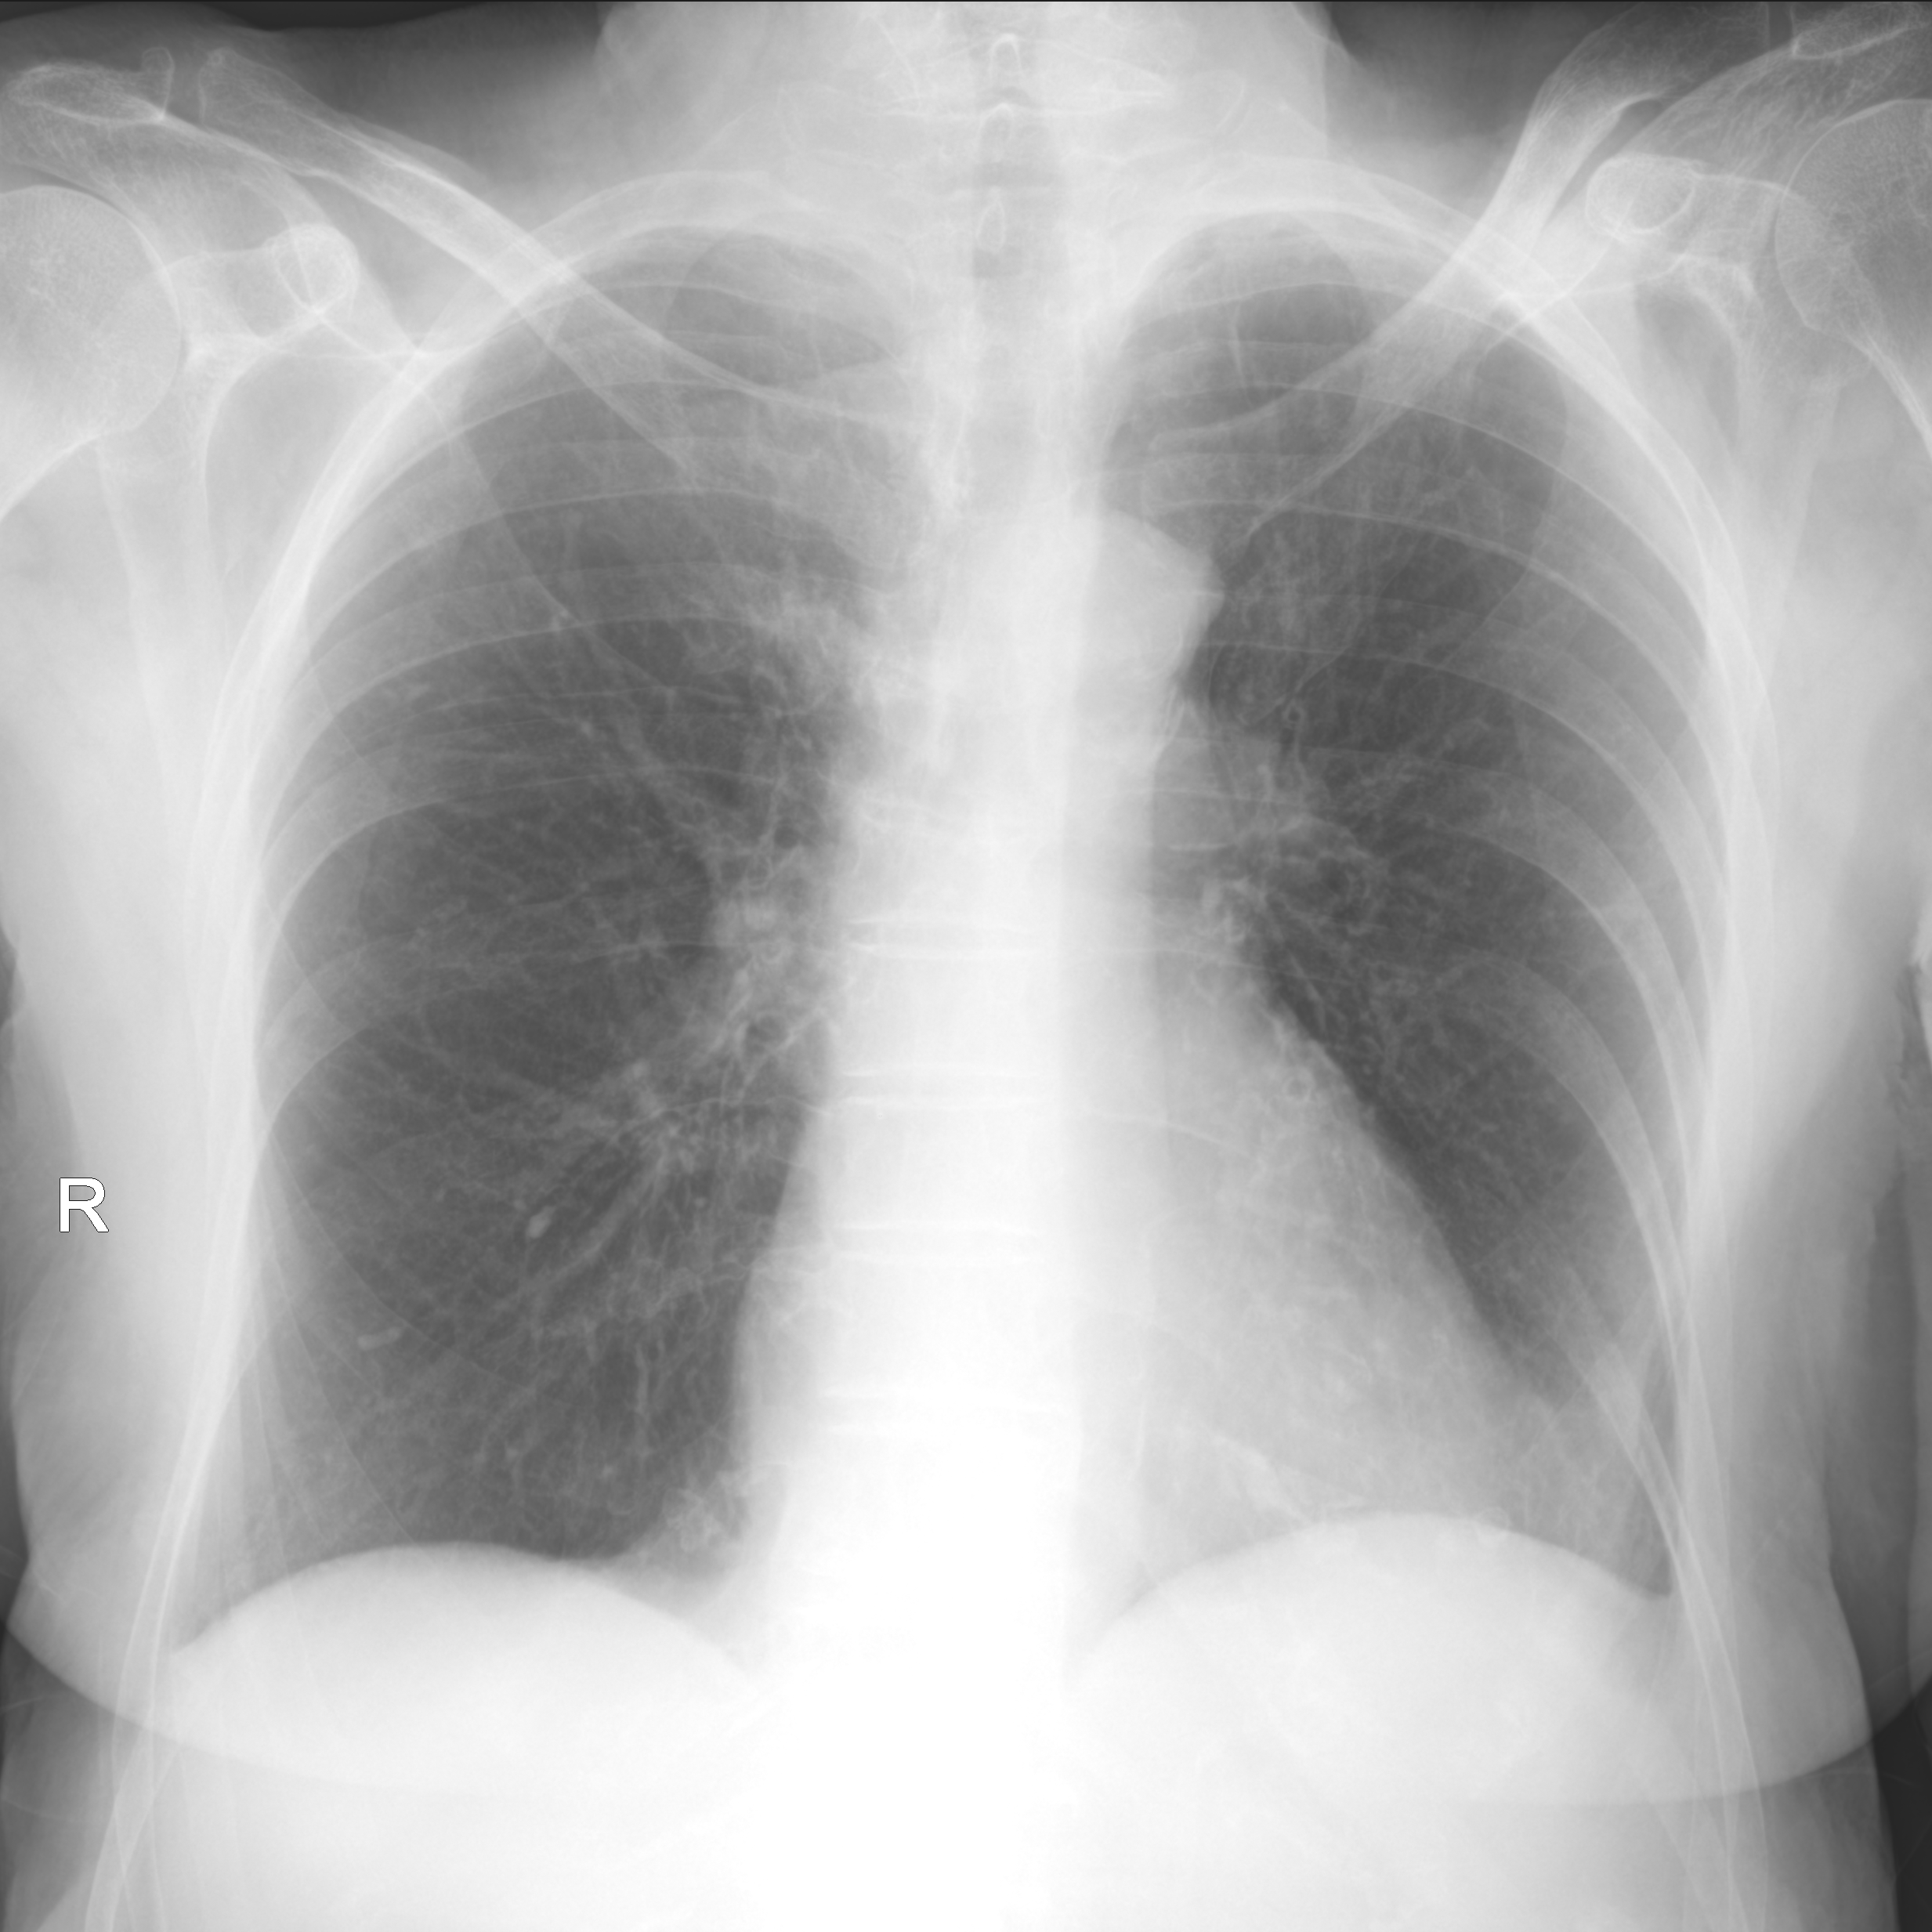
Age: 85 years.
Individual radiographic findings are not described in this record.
Examination: chest radiograph
Sex: female
COVID-19 swab: negative (virus not detected)